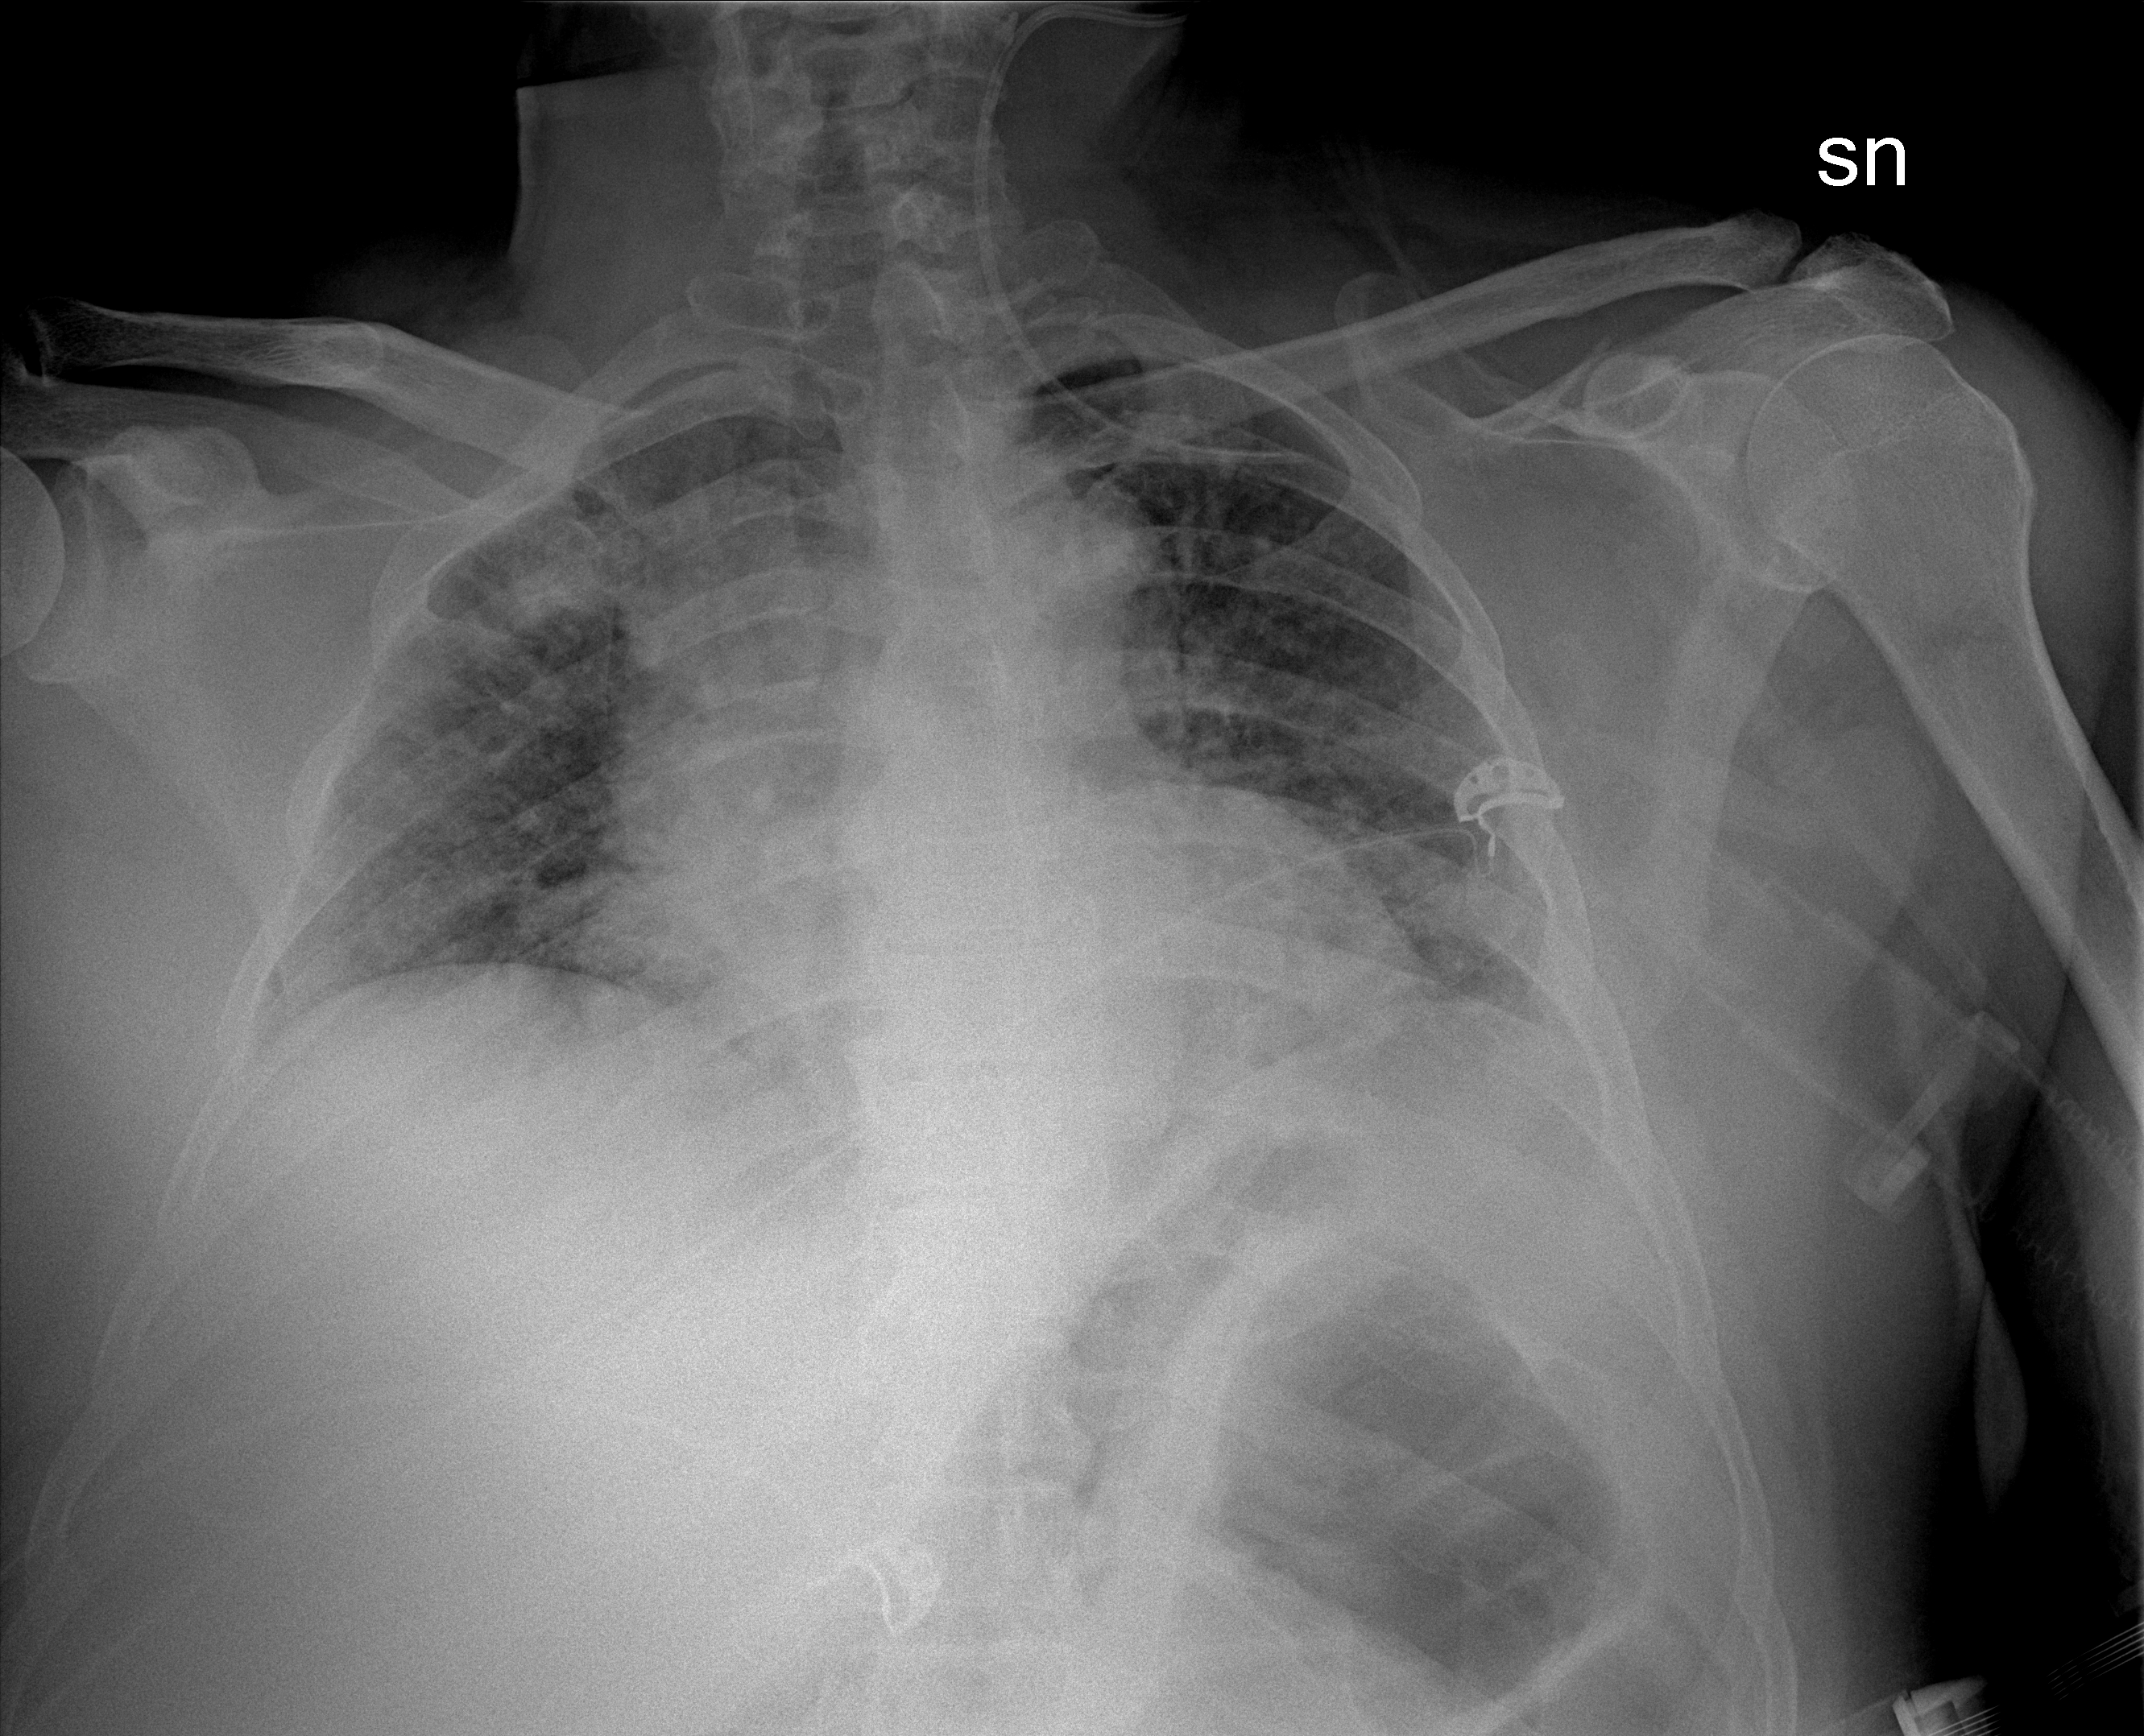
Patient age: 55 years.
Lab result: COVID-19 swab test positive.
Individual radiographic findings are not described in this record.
Examination: chest radiograph
Projection: AP
Sex: male
Radiologist review: radiological finding recorded